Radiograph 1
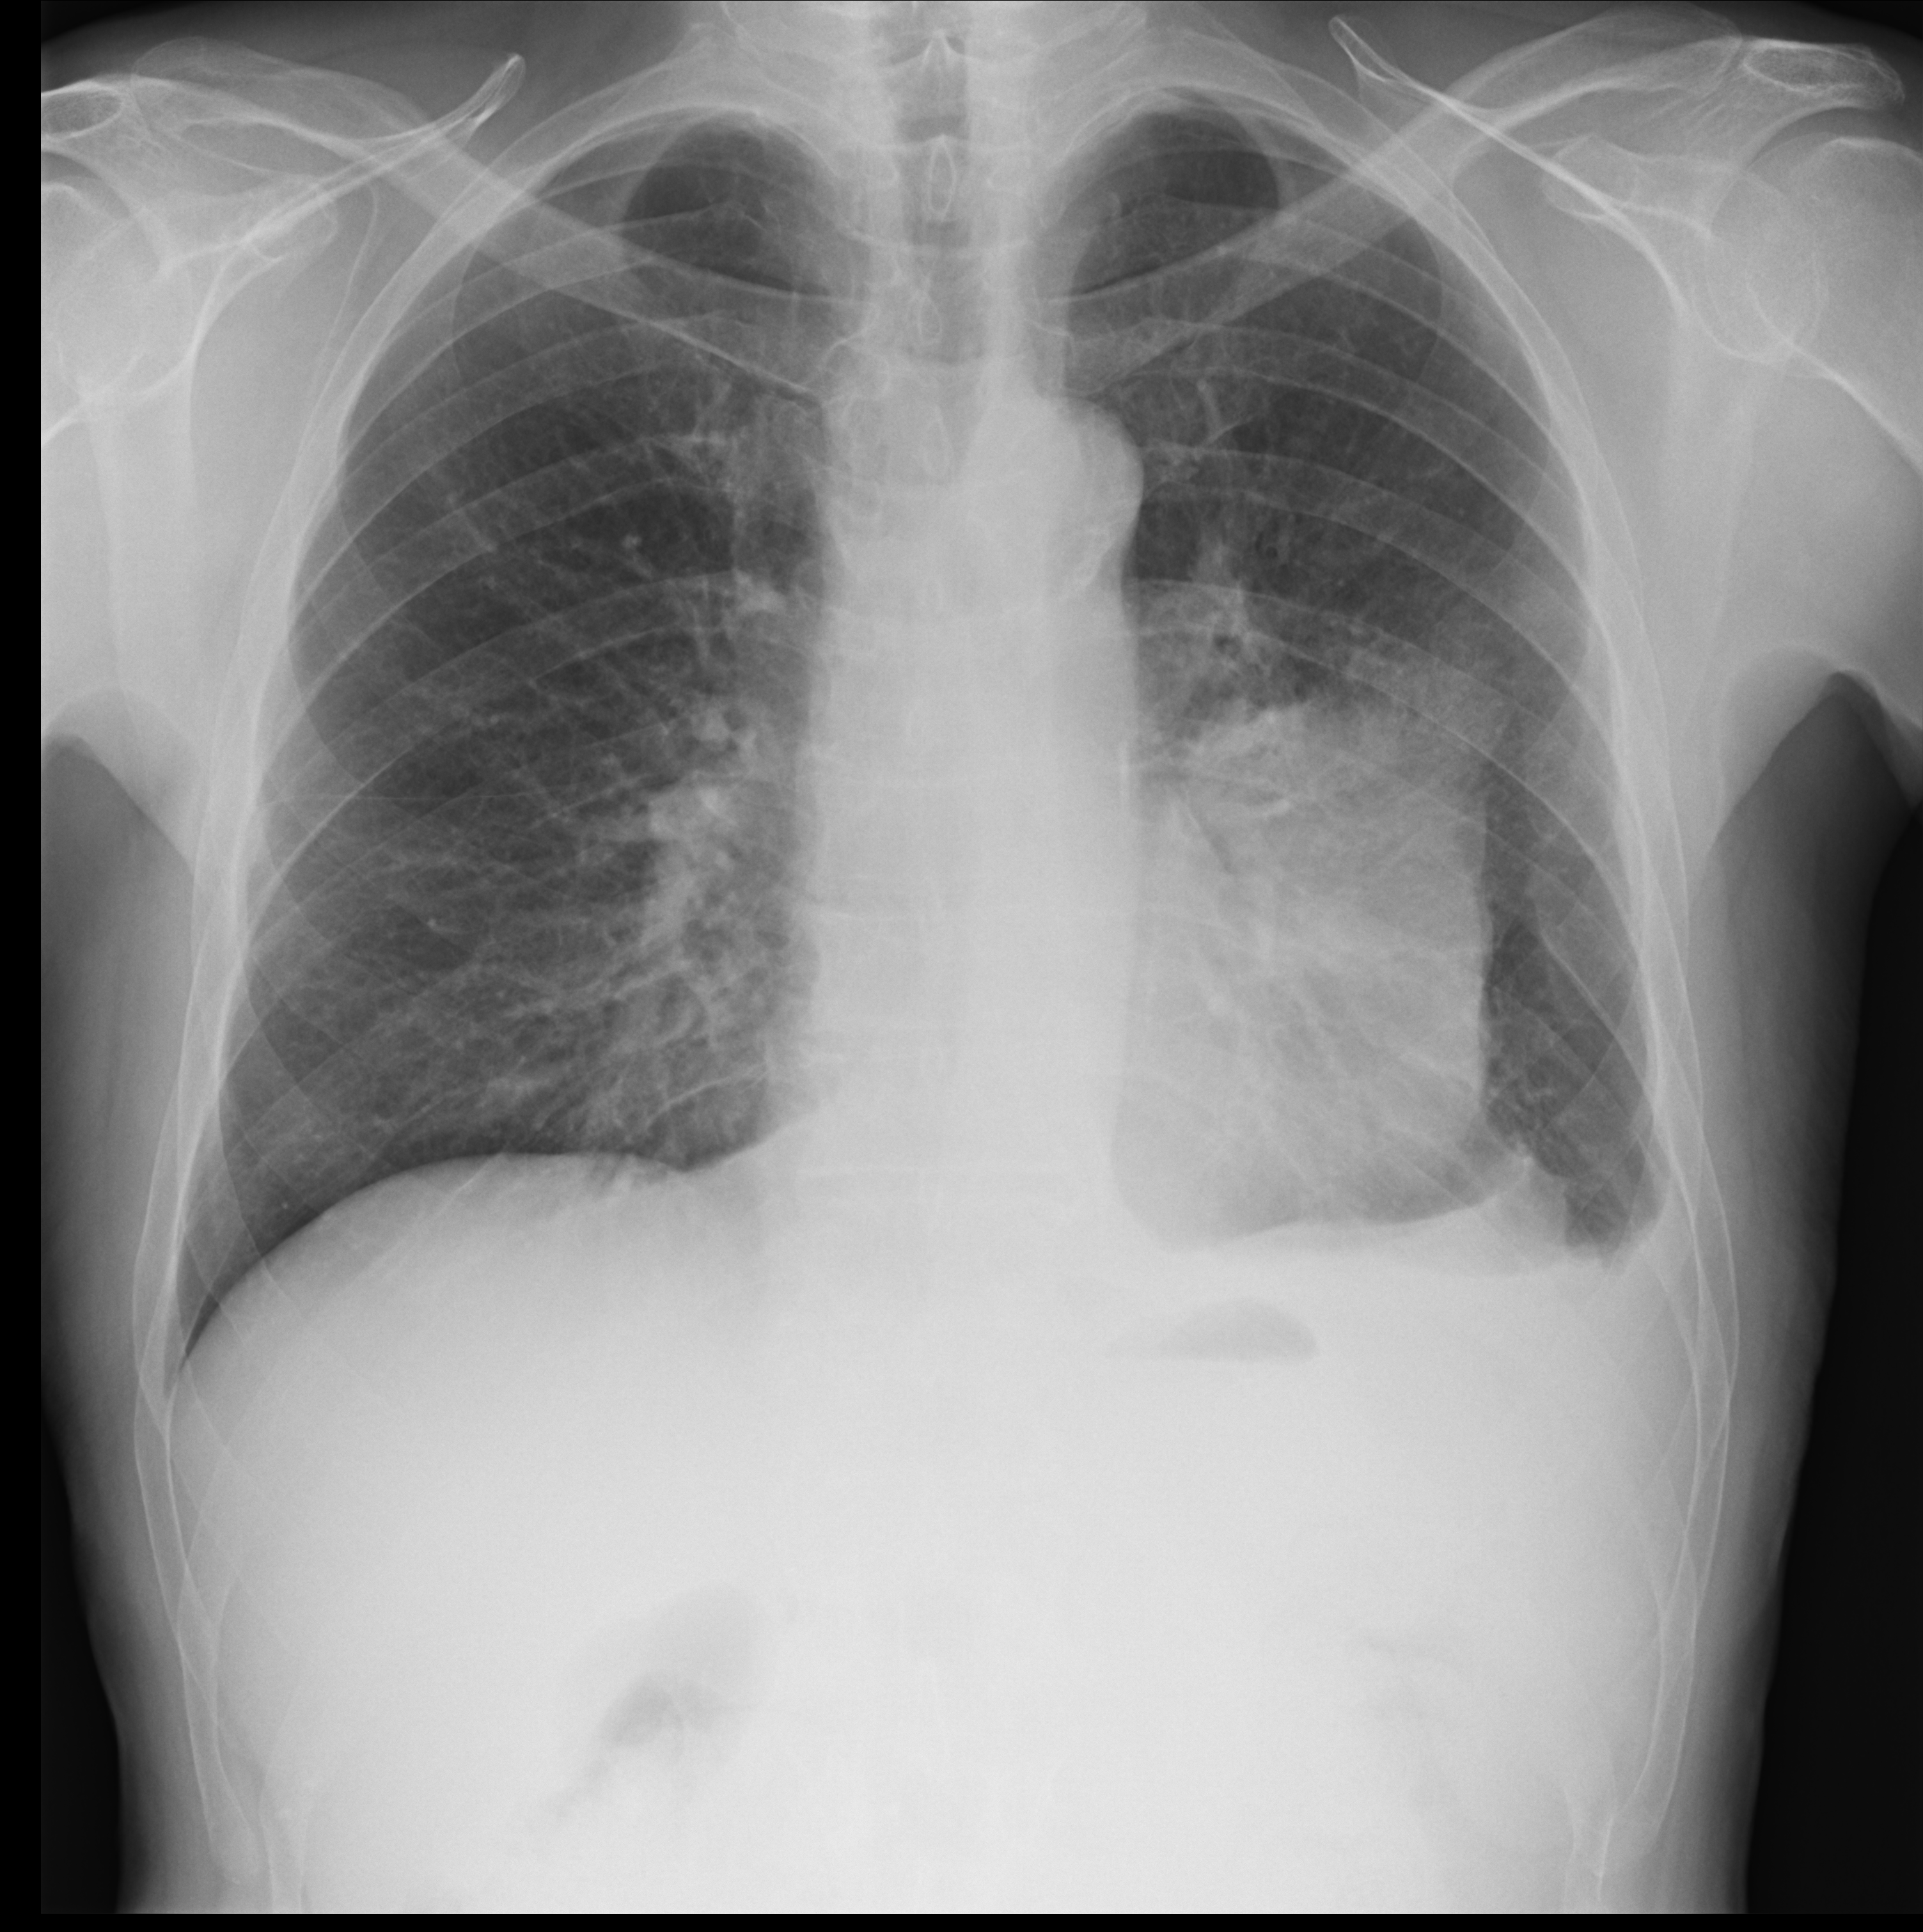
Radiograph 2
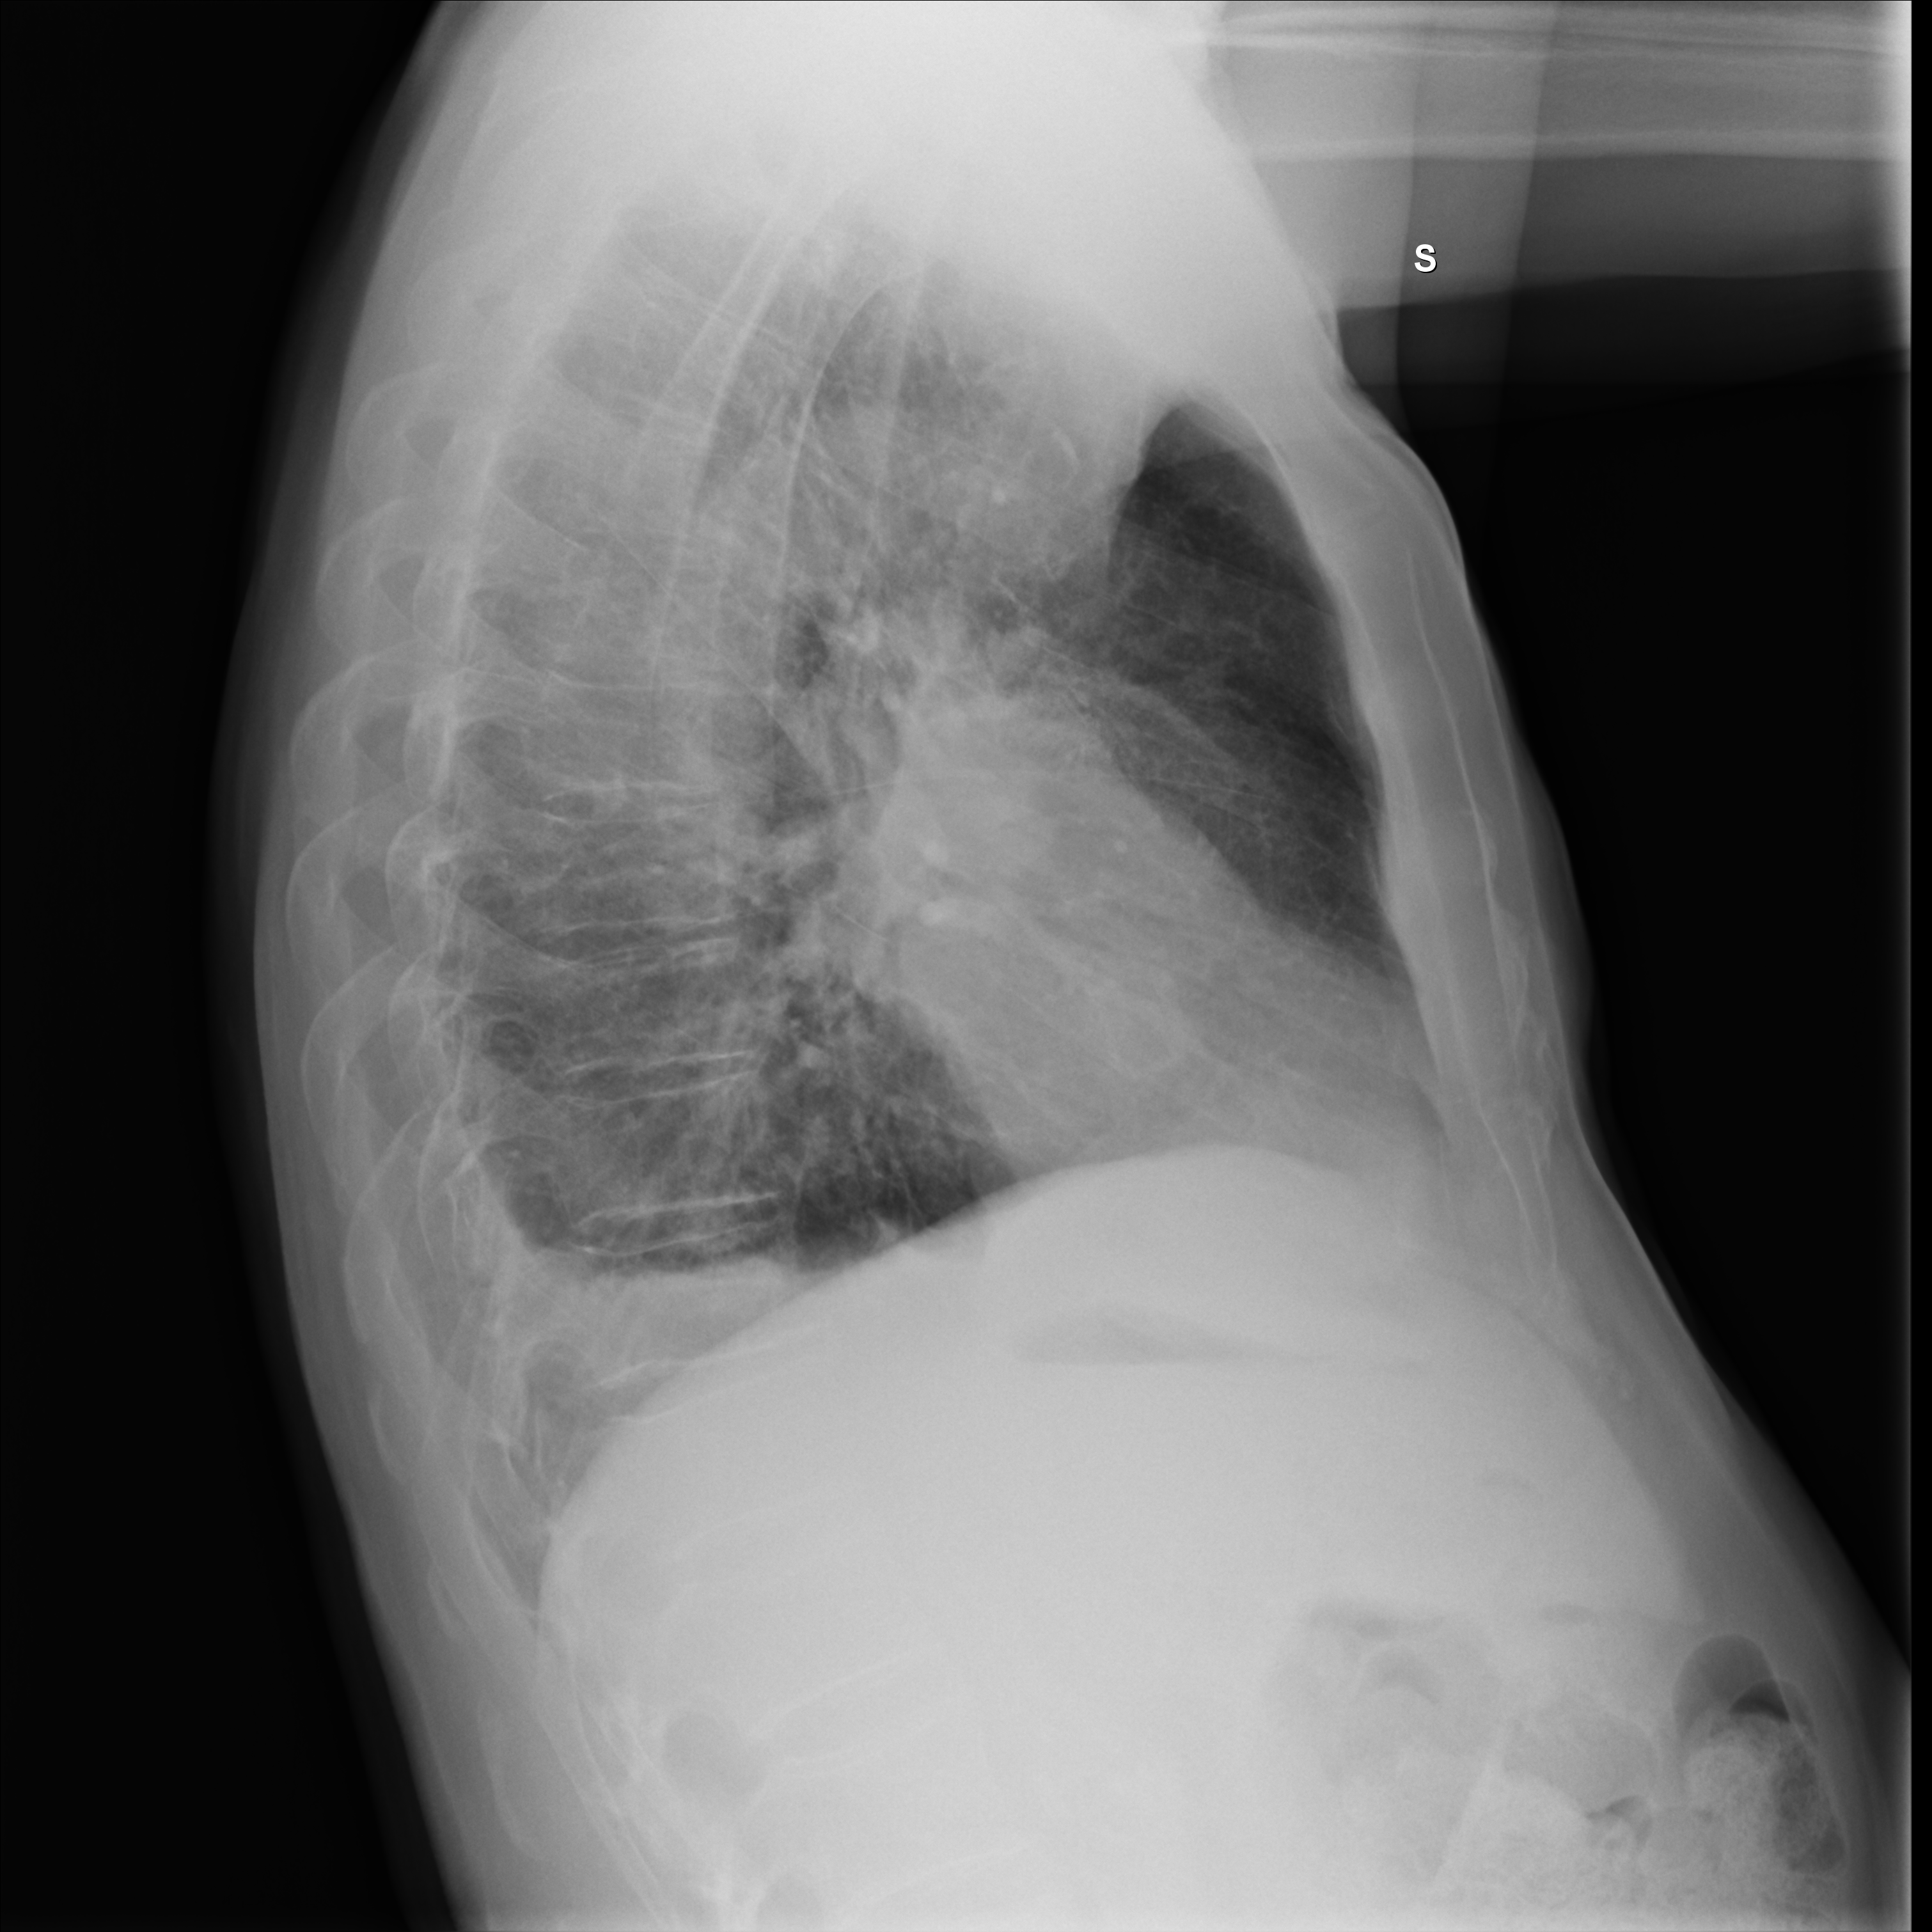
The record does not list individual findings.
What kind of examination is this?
Two chest films of the same patient: PA (Radiograph 1), lateral (Radiograph 2).
The patient tested negative for COVID-19 on a nasopharyngeal swab.
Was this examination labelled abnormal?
Yes. The examination was labelled abnormal.